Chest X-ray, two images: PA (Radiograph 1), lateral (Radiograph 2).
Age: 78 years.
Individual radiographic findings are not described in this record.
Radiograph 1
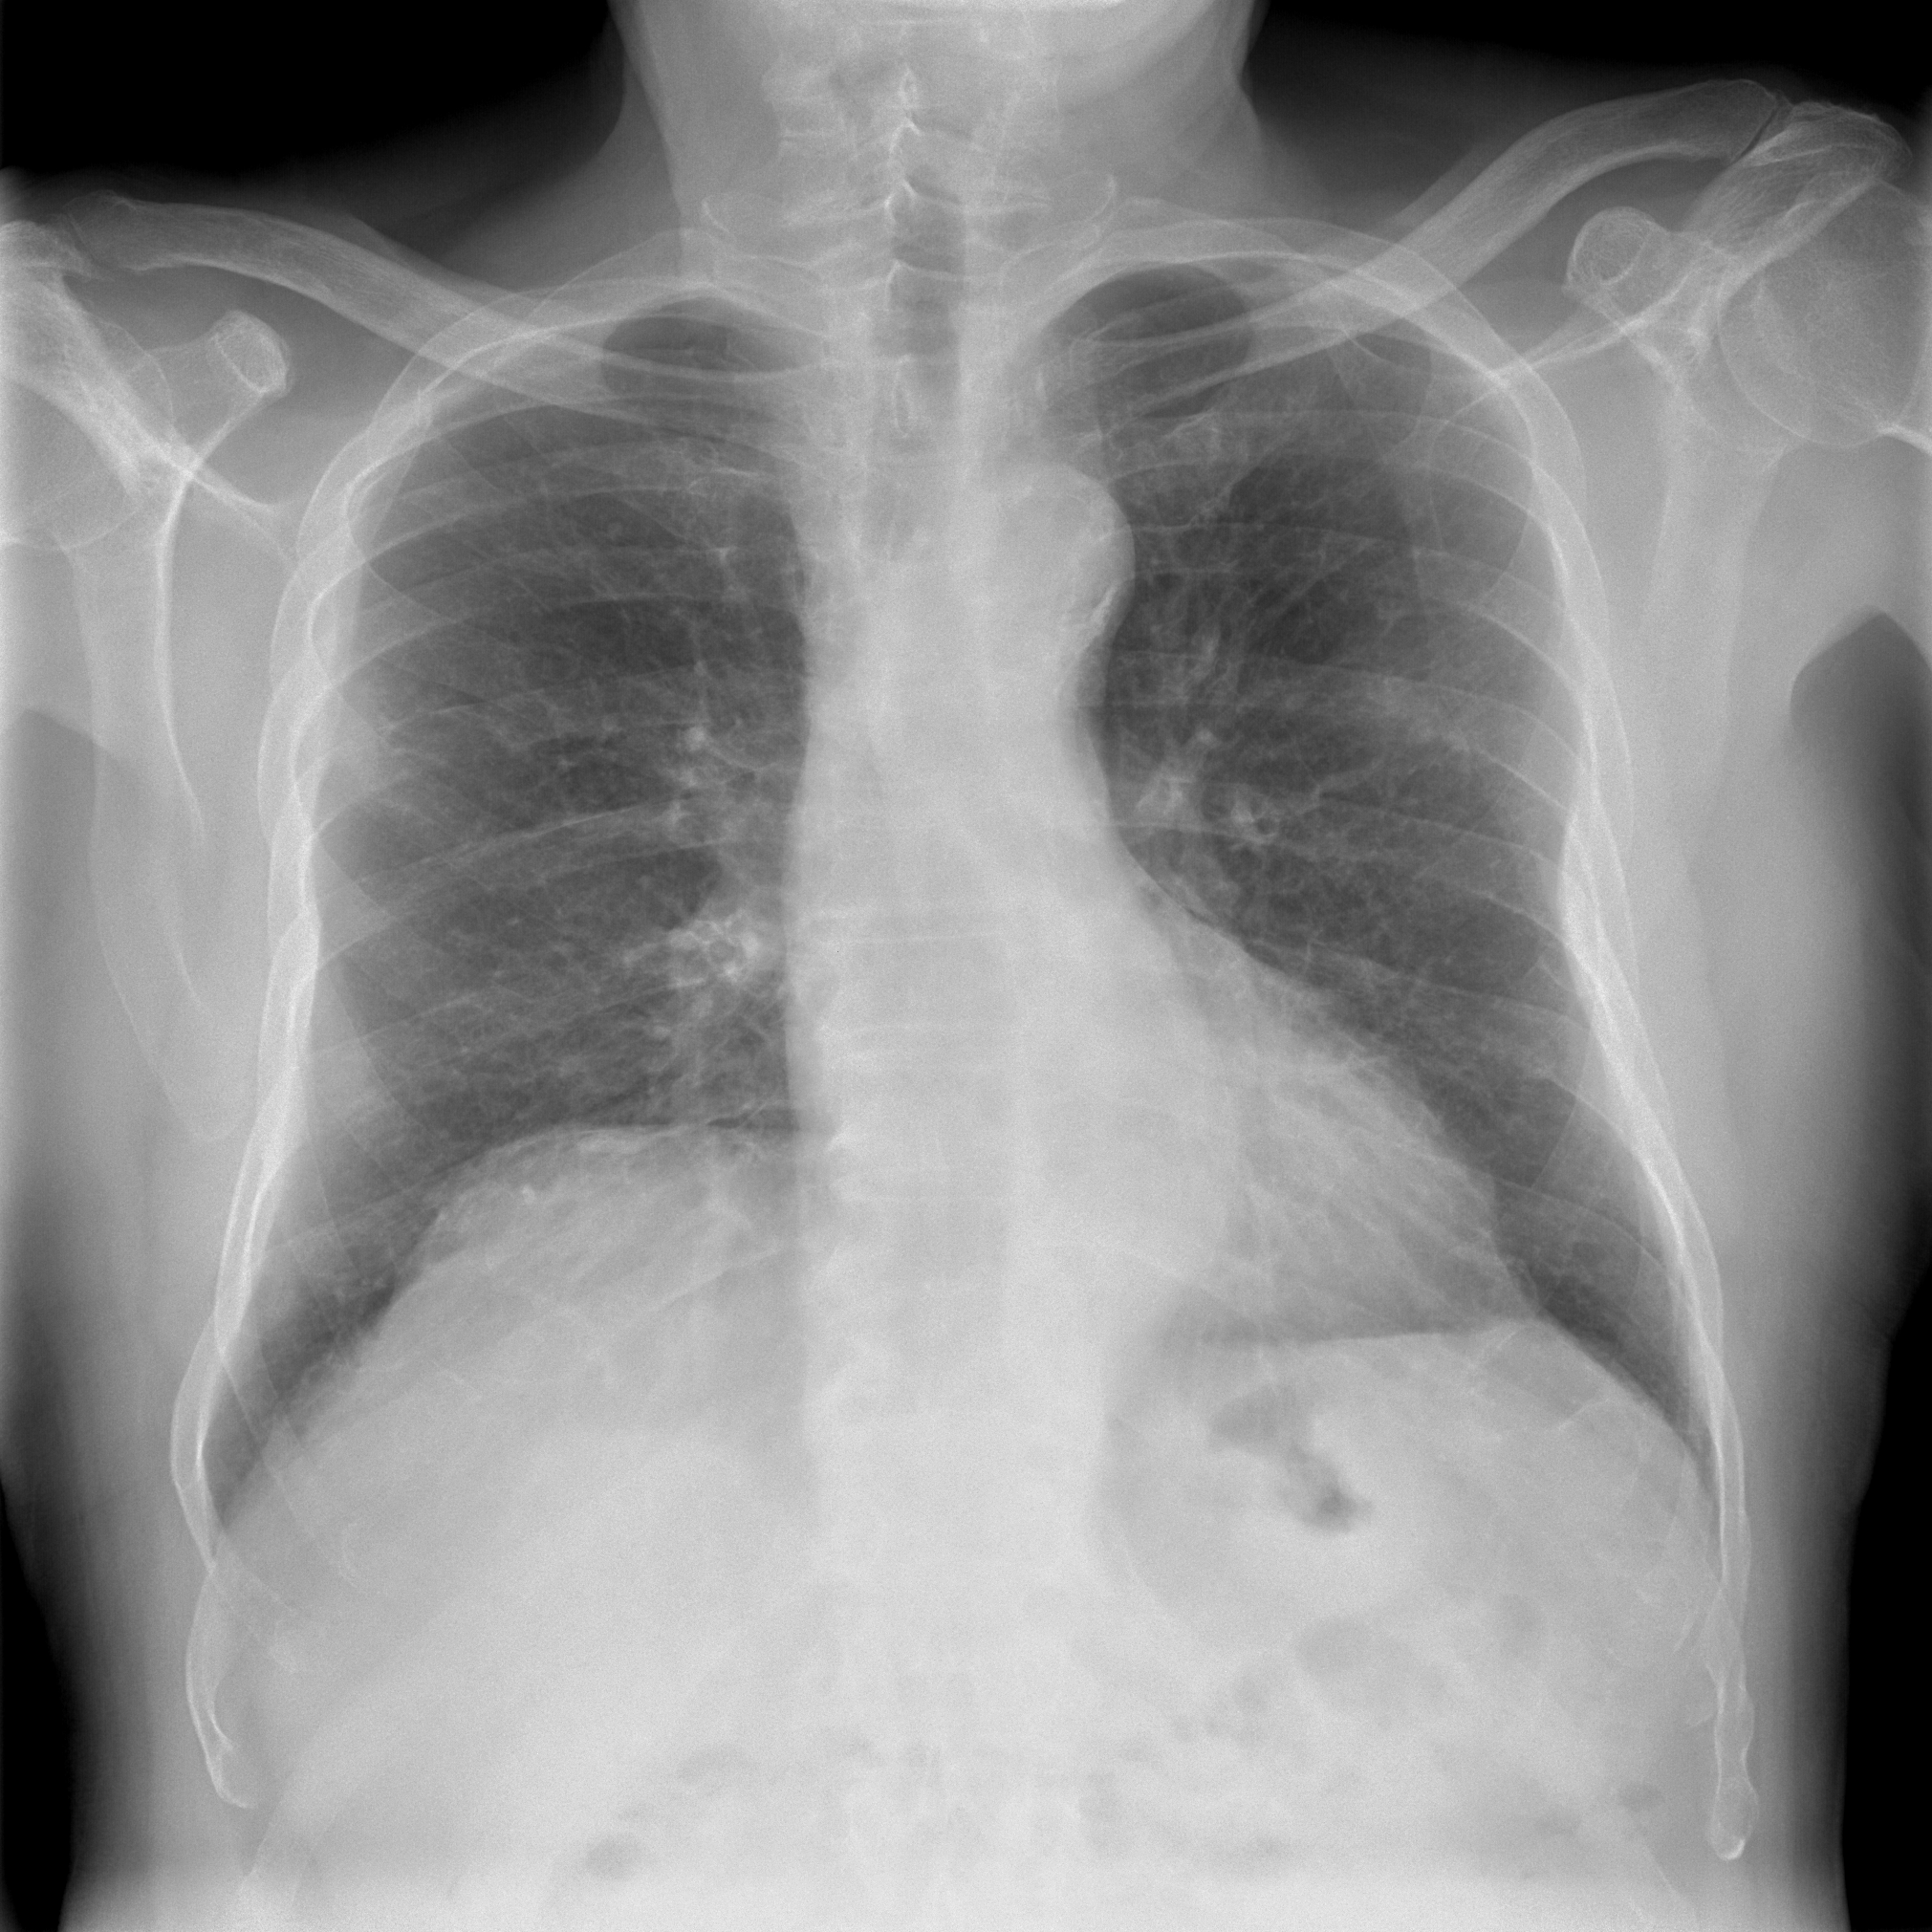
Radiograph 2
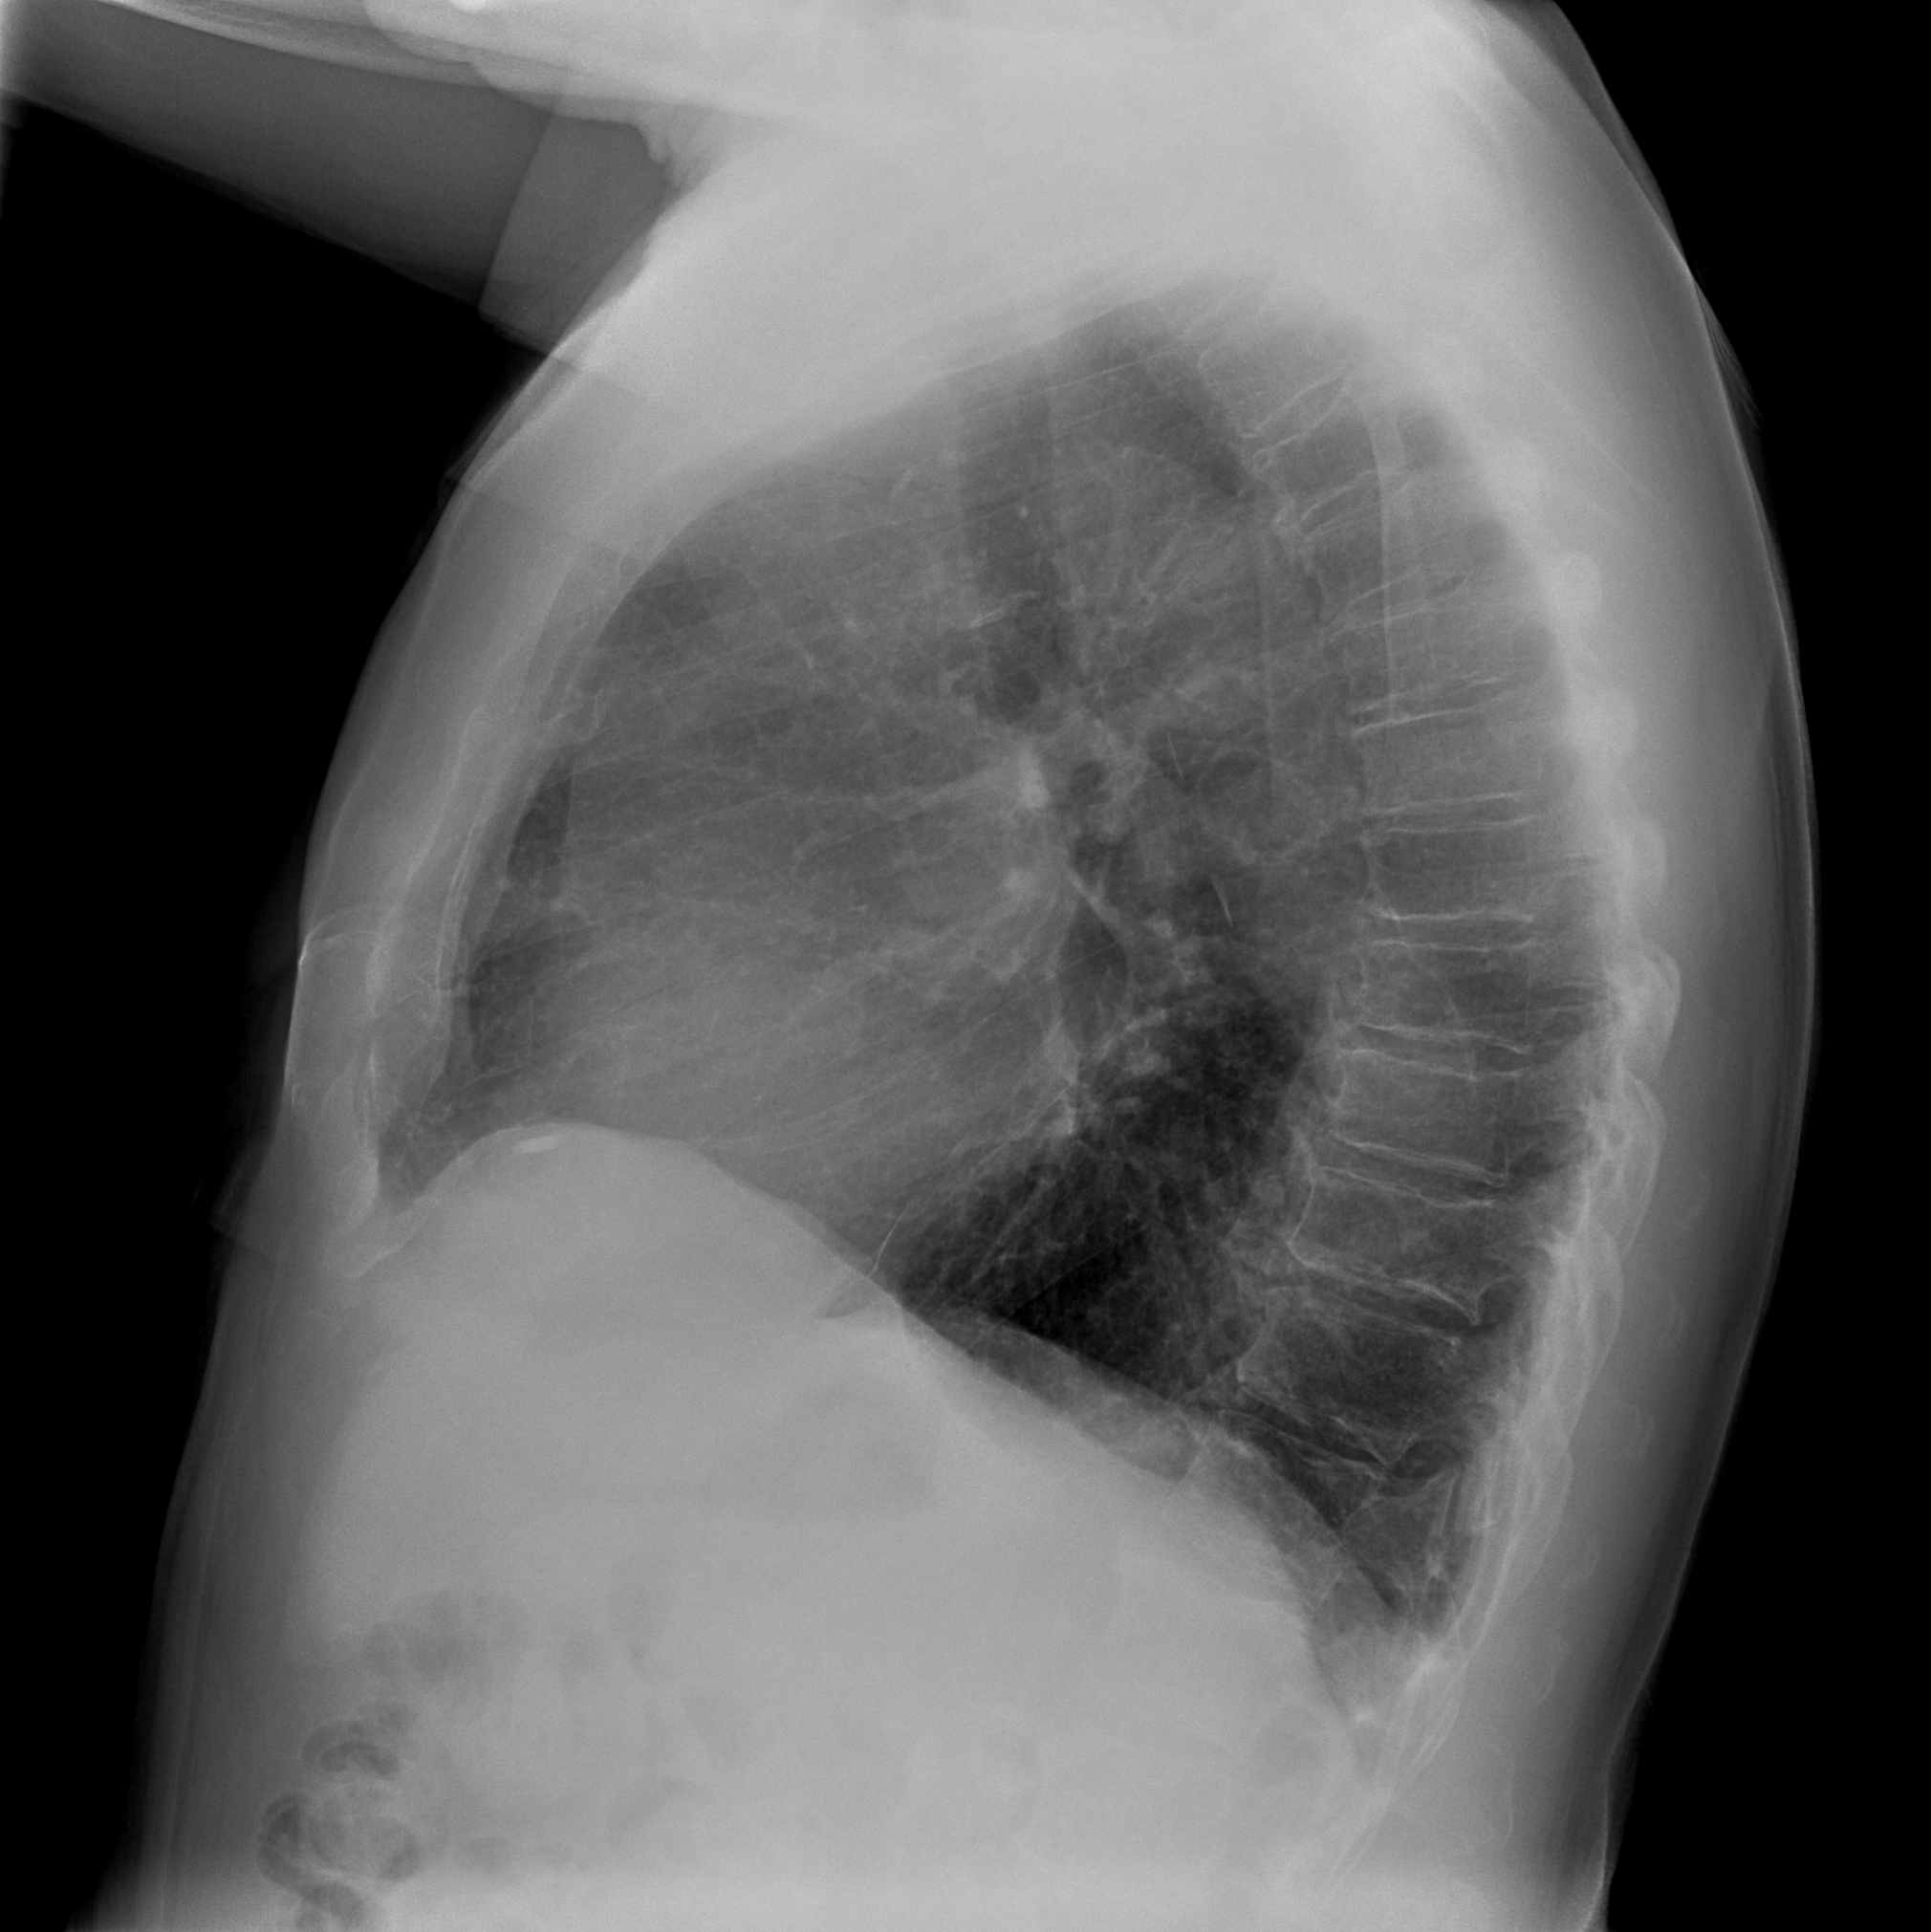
{
  "sex": "male",
  "covid19_swab": "positive",
  "recorded_assessment": "no apparent lung pathology"
}